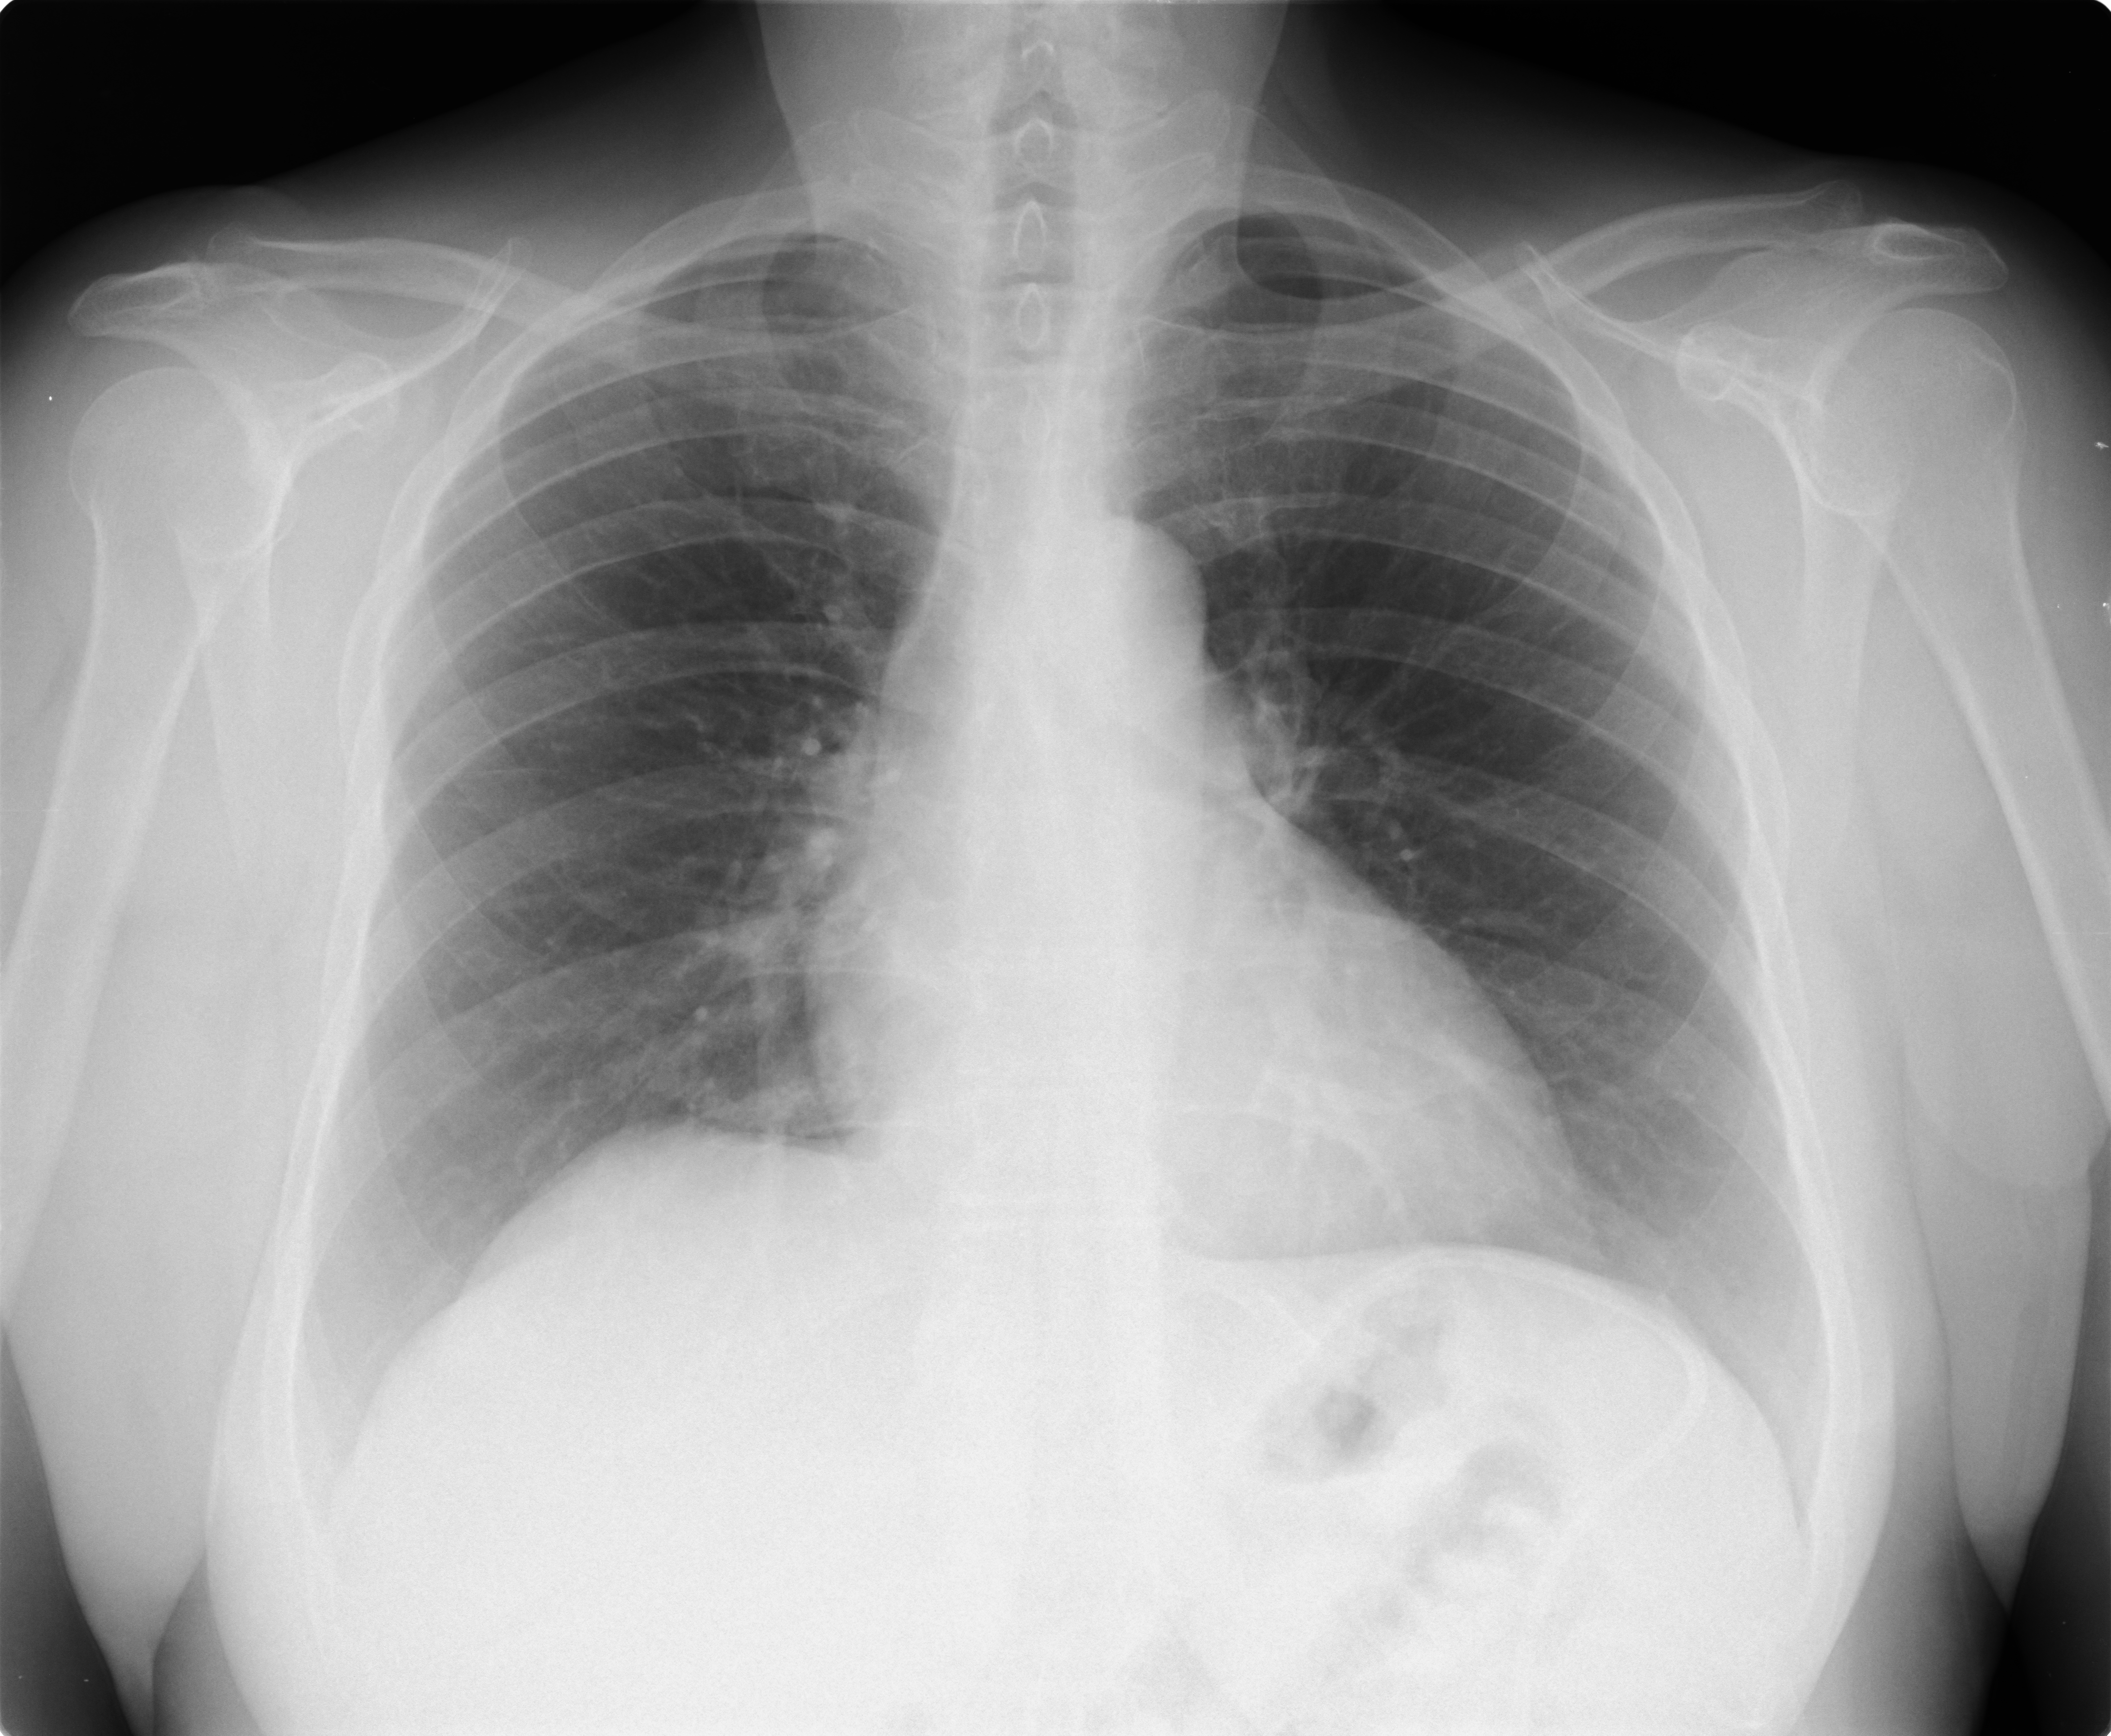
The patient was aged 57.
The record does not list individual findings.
{
  "study": "CXR",
  "patient_sex": "female",
  "sars_cov_2_swab": "positive",
  "radiologist_label": "no apparent lung finding recorded"
}